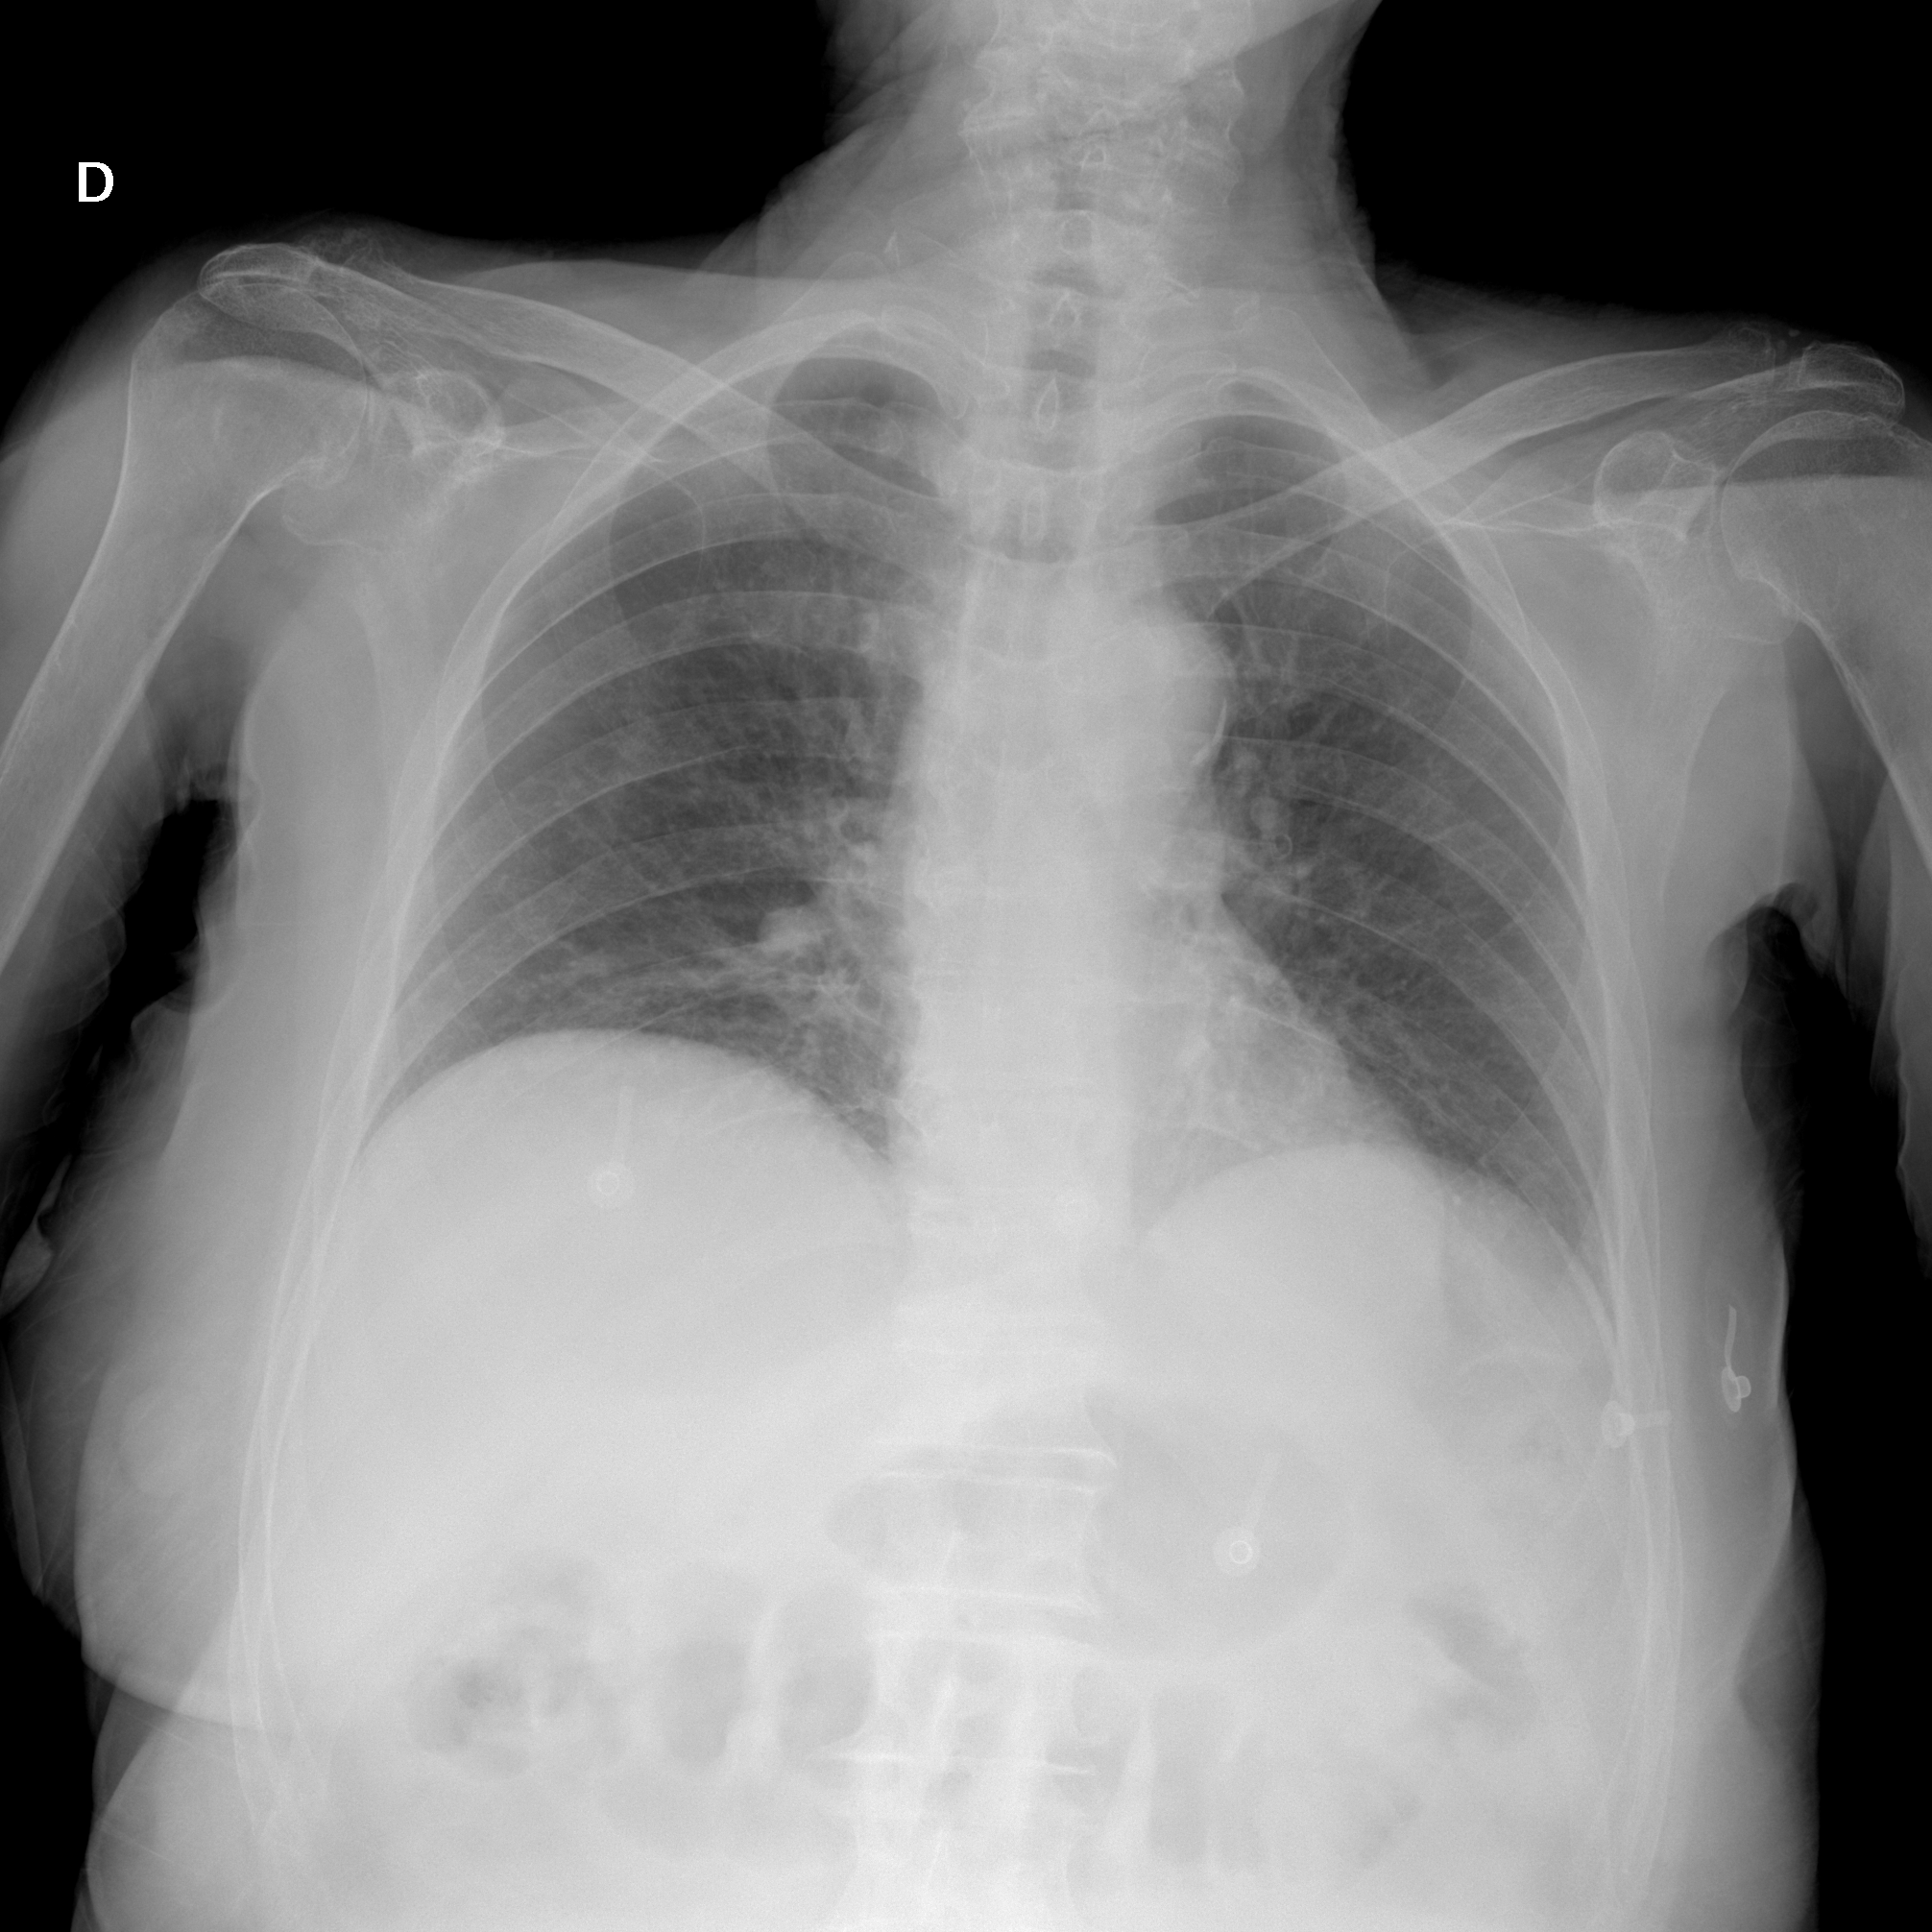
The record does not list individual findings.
{
  "exam": "chest radiograph",
  "projection": "AP",
  "covid19_swab": "negative",
  "recorded_assessment": "no apparent lung abnormality"
}